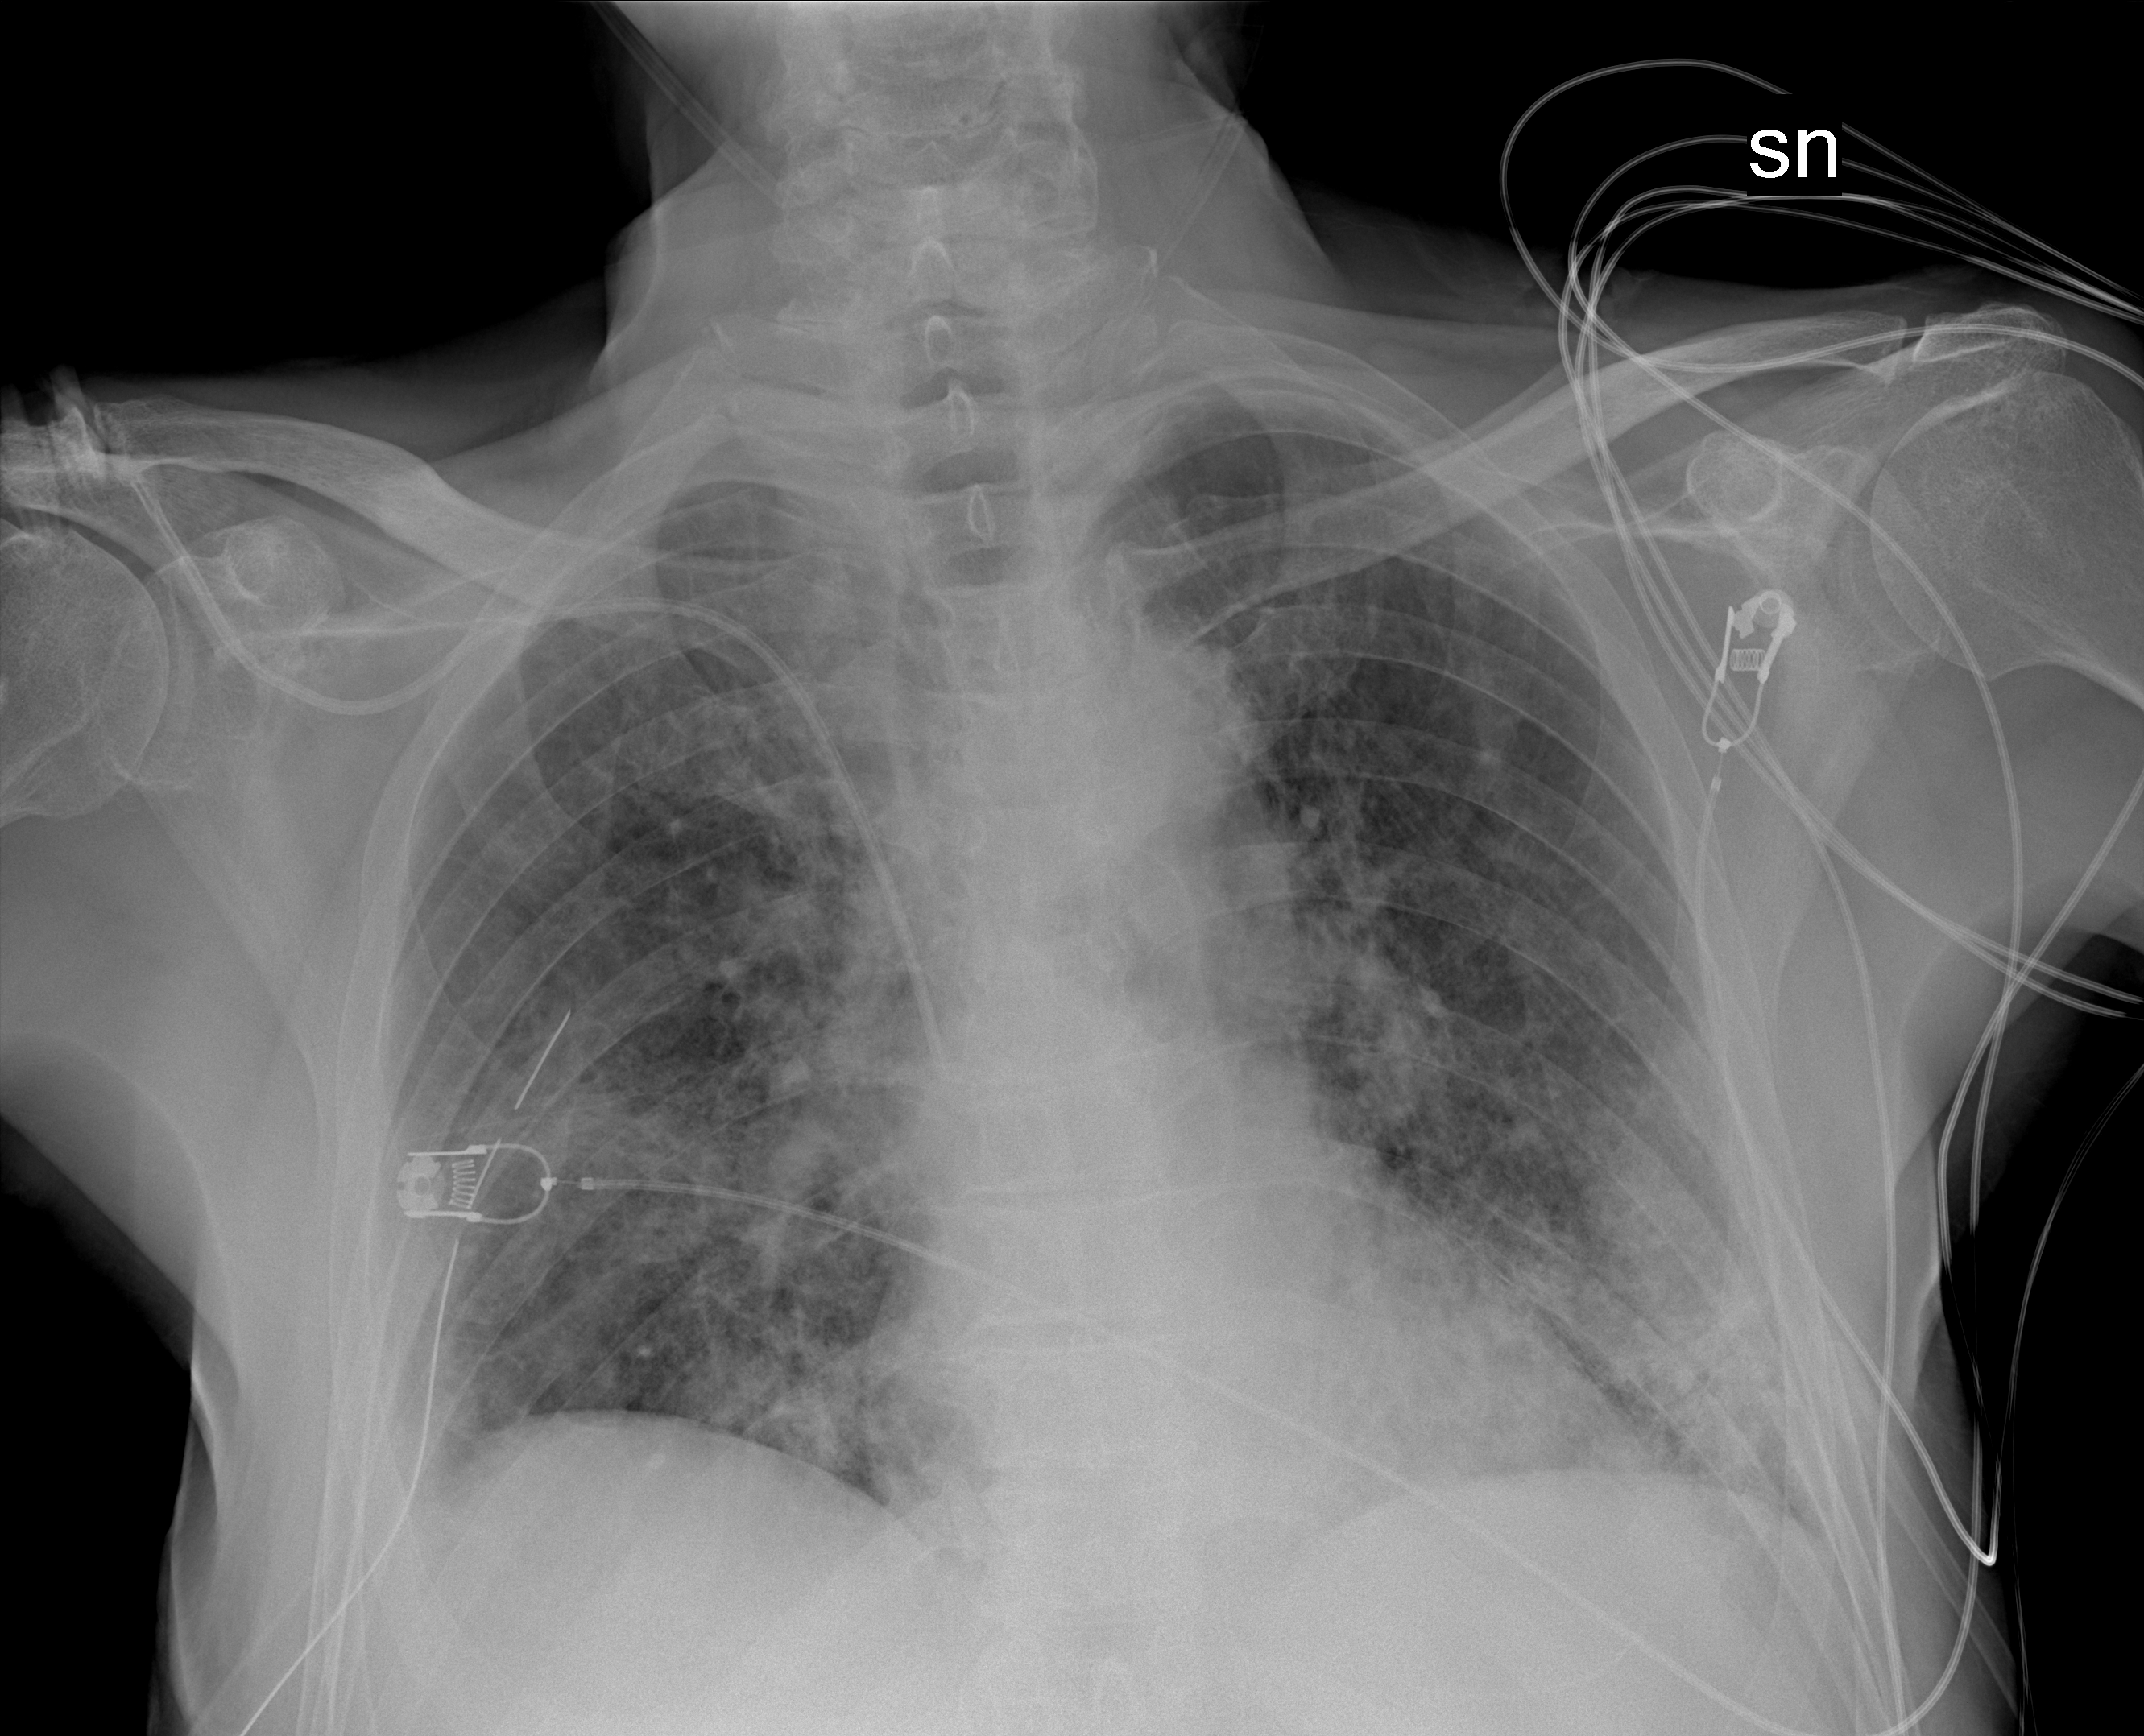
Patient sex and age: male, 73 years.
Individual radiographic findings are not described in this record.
Chest X-ray, AP (anteroposterior) projection.
The nasopharyngeal swab was positive for SARS-CoV-2.
Radiologists classed the examination as showing a radiological finding.